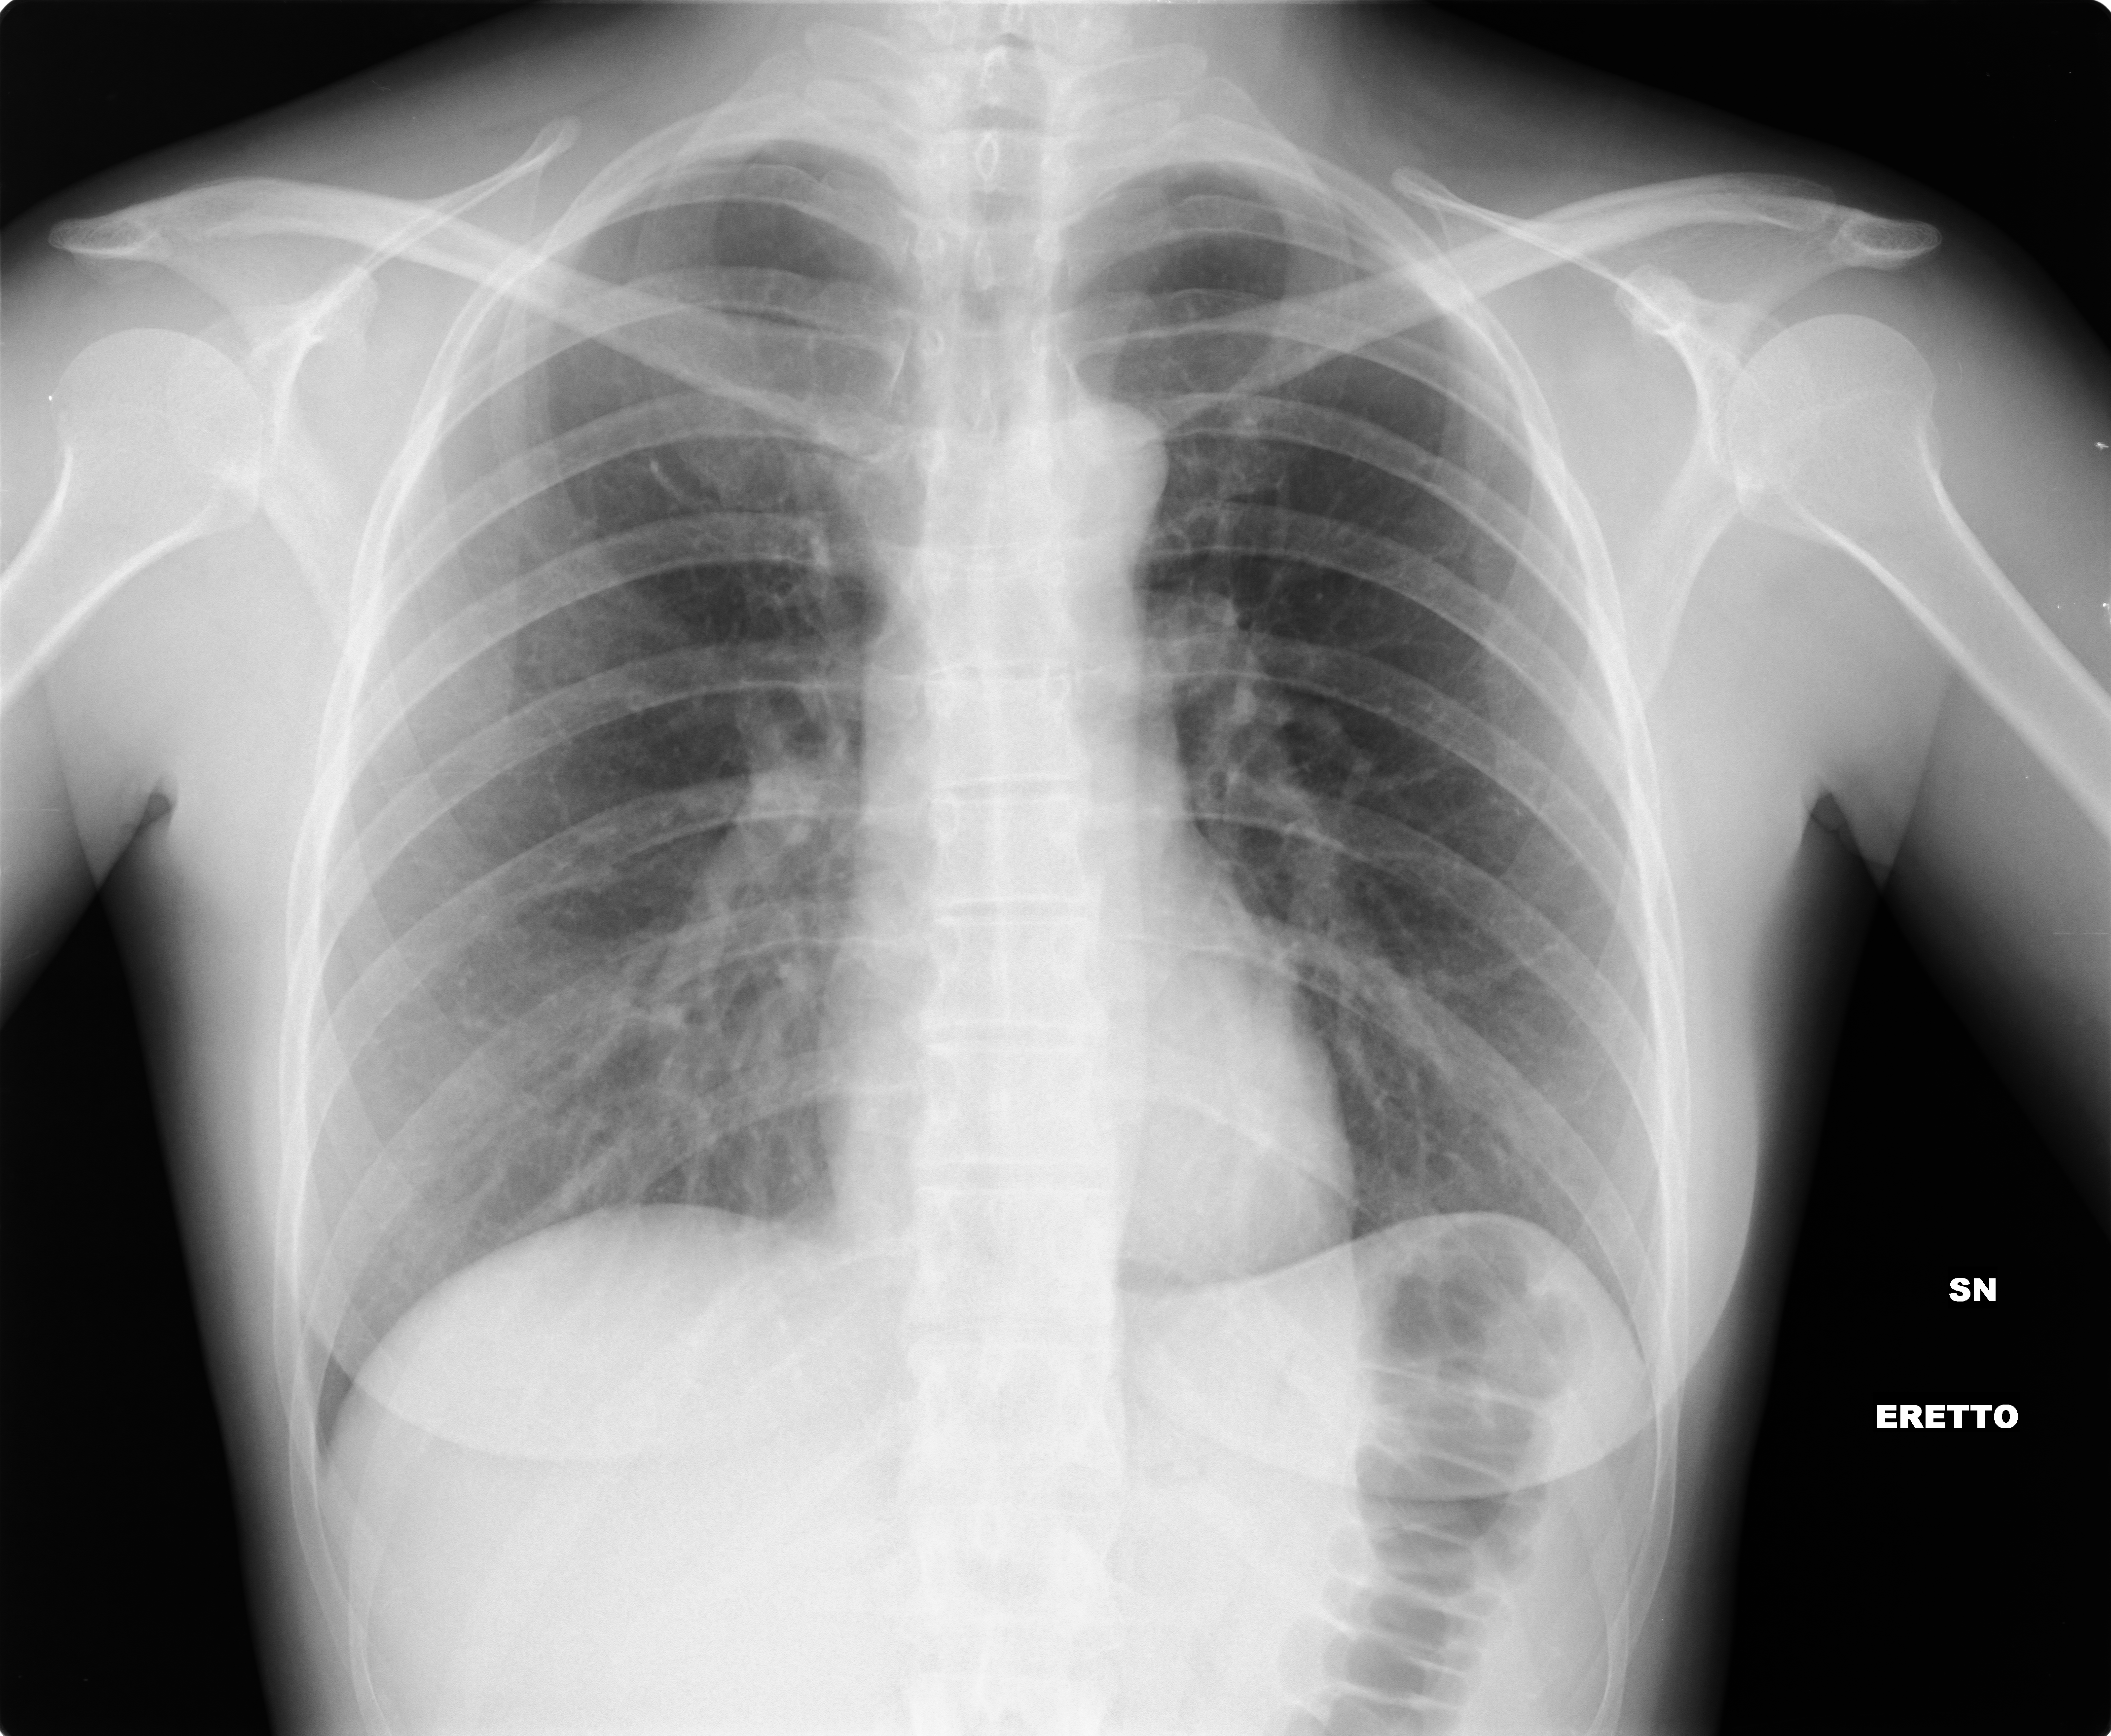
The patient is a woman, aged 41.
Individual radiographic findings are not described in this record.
Chest radiograph.
Radiologists recorded no apparent lung abnormality.
The patient's COVID-19 swab test came back negative.